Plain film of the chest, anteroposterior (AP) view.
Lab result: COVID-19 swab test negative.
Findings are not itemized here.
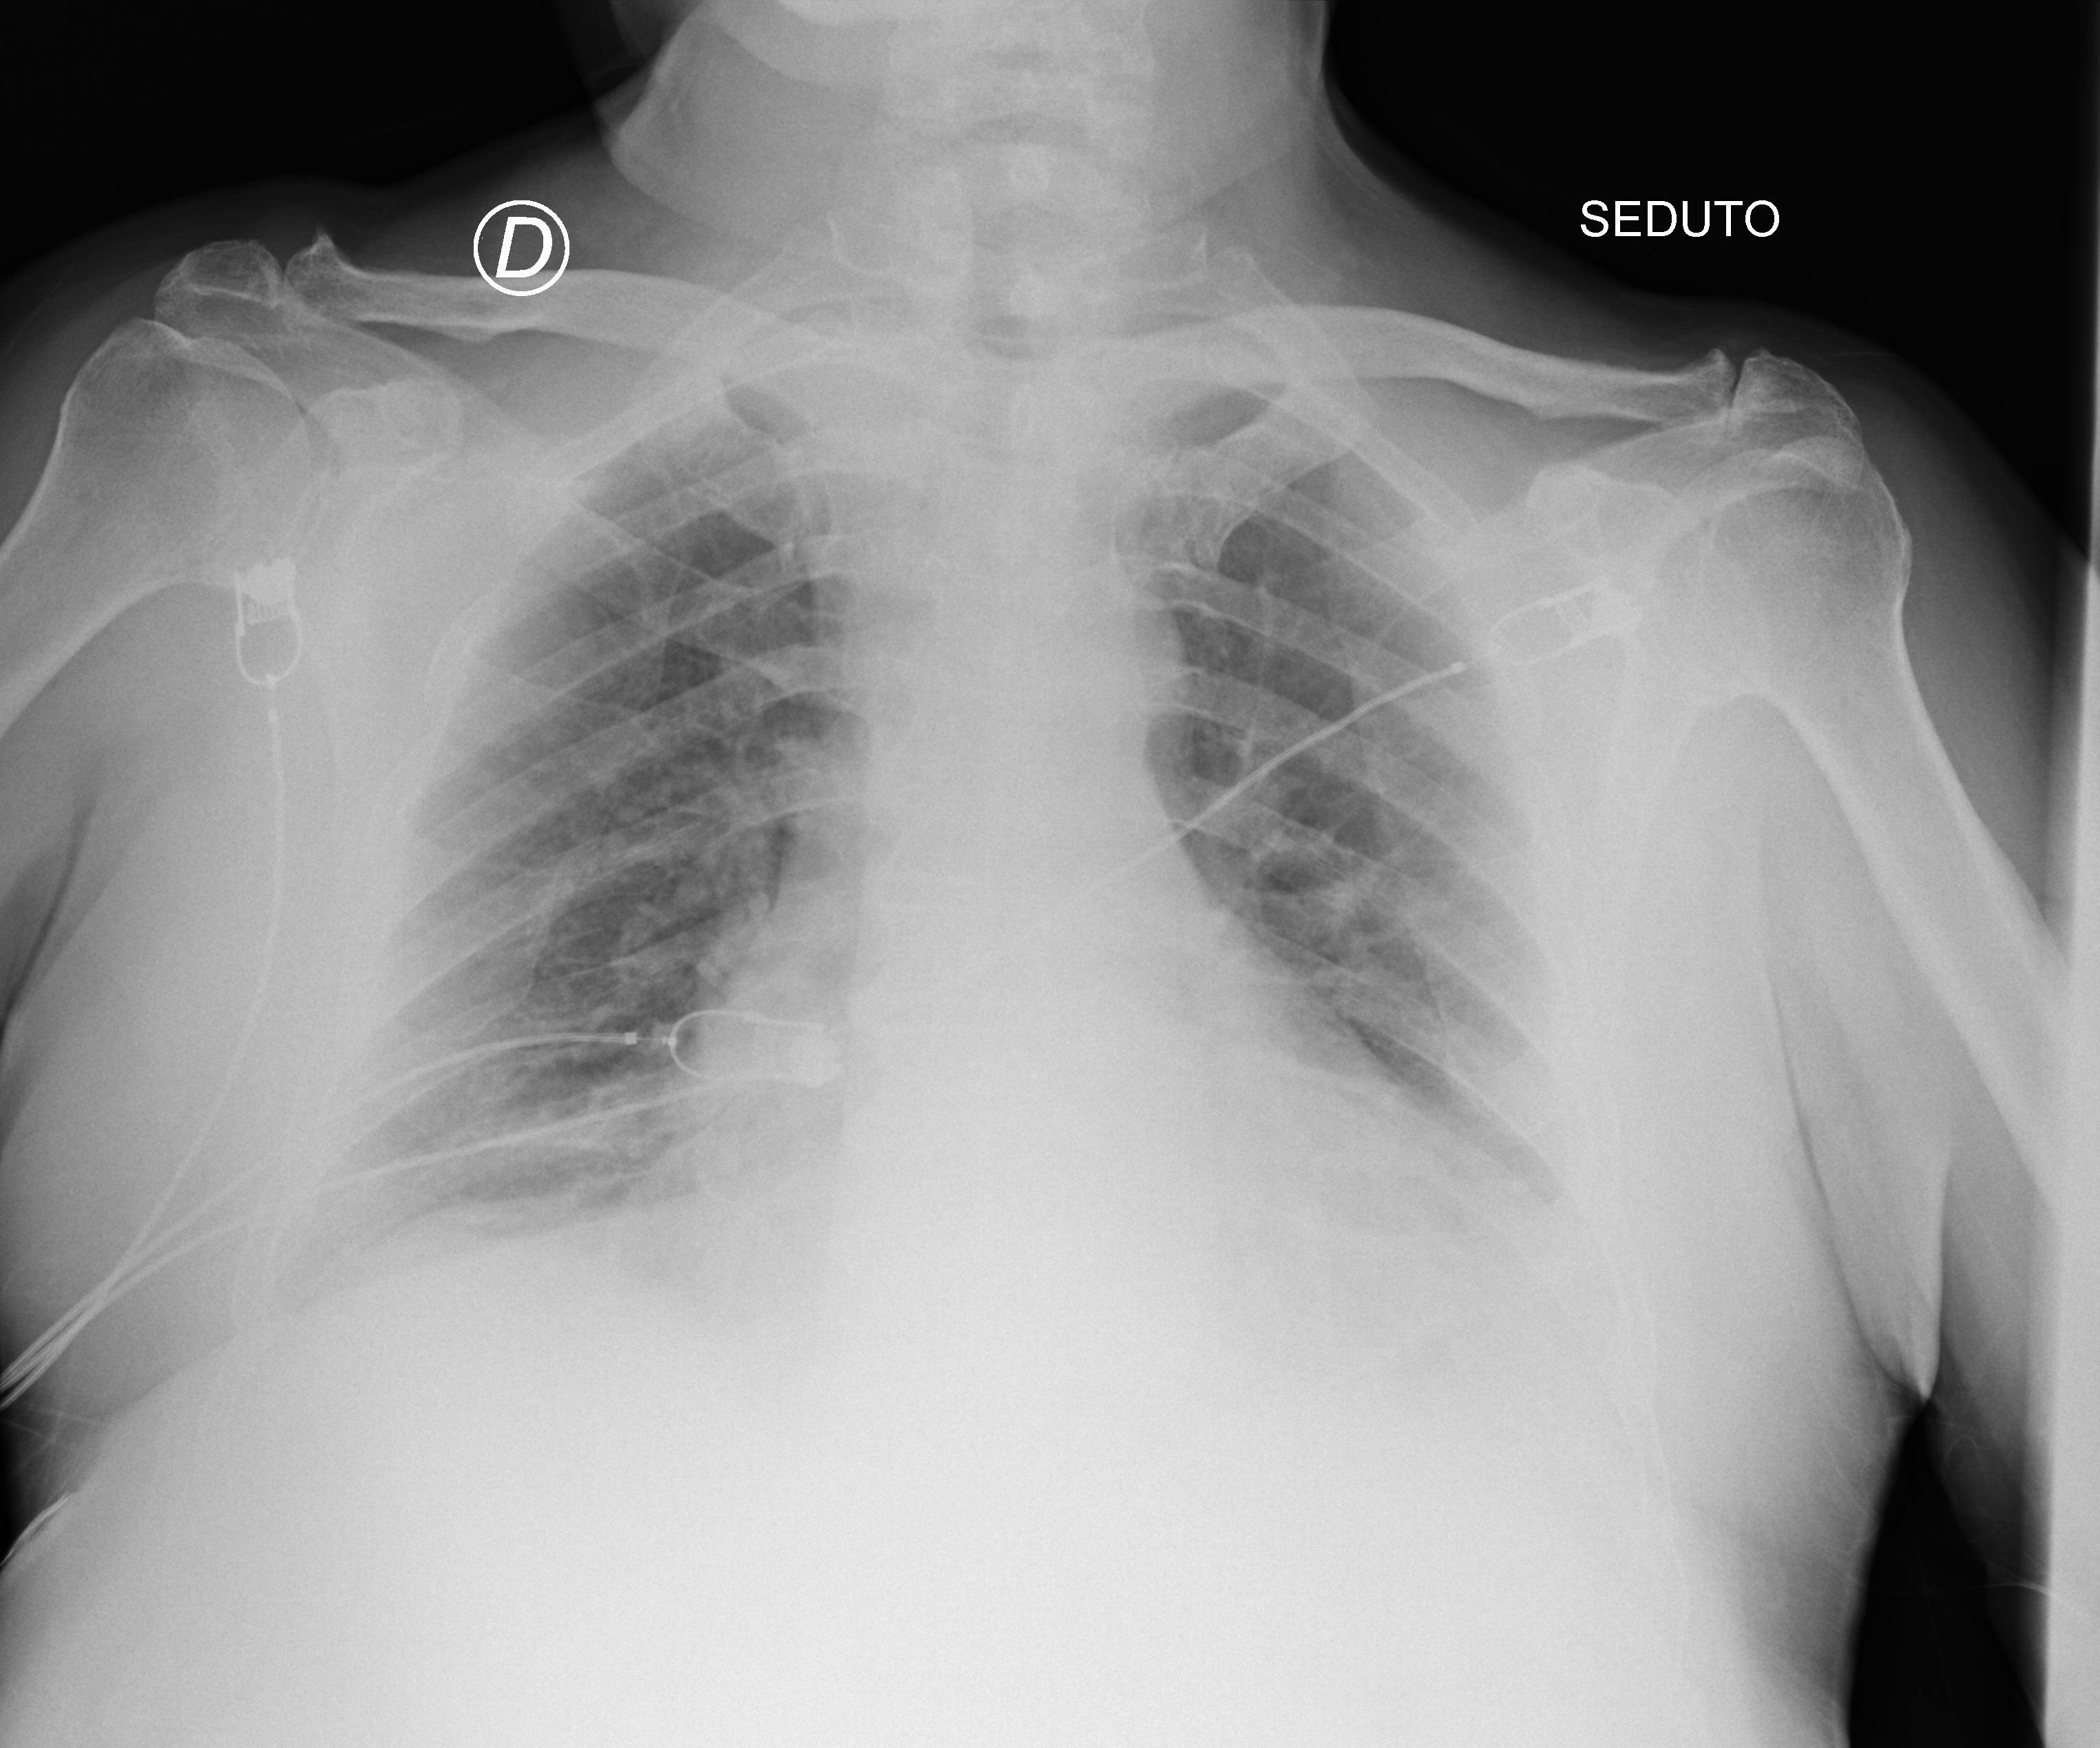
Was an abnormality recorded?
Yes. At least one radiological finding was recorded.